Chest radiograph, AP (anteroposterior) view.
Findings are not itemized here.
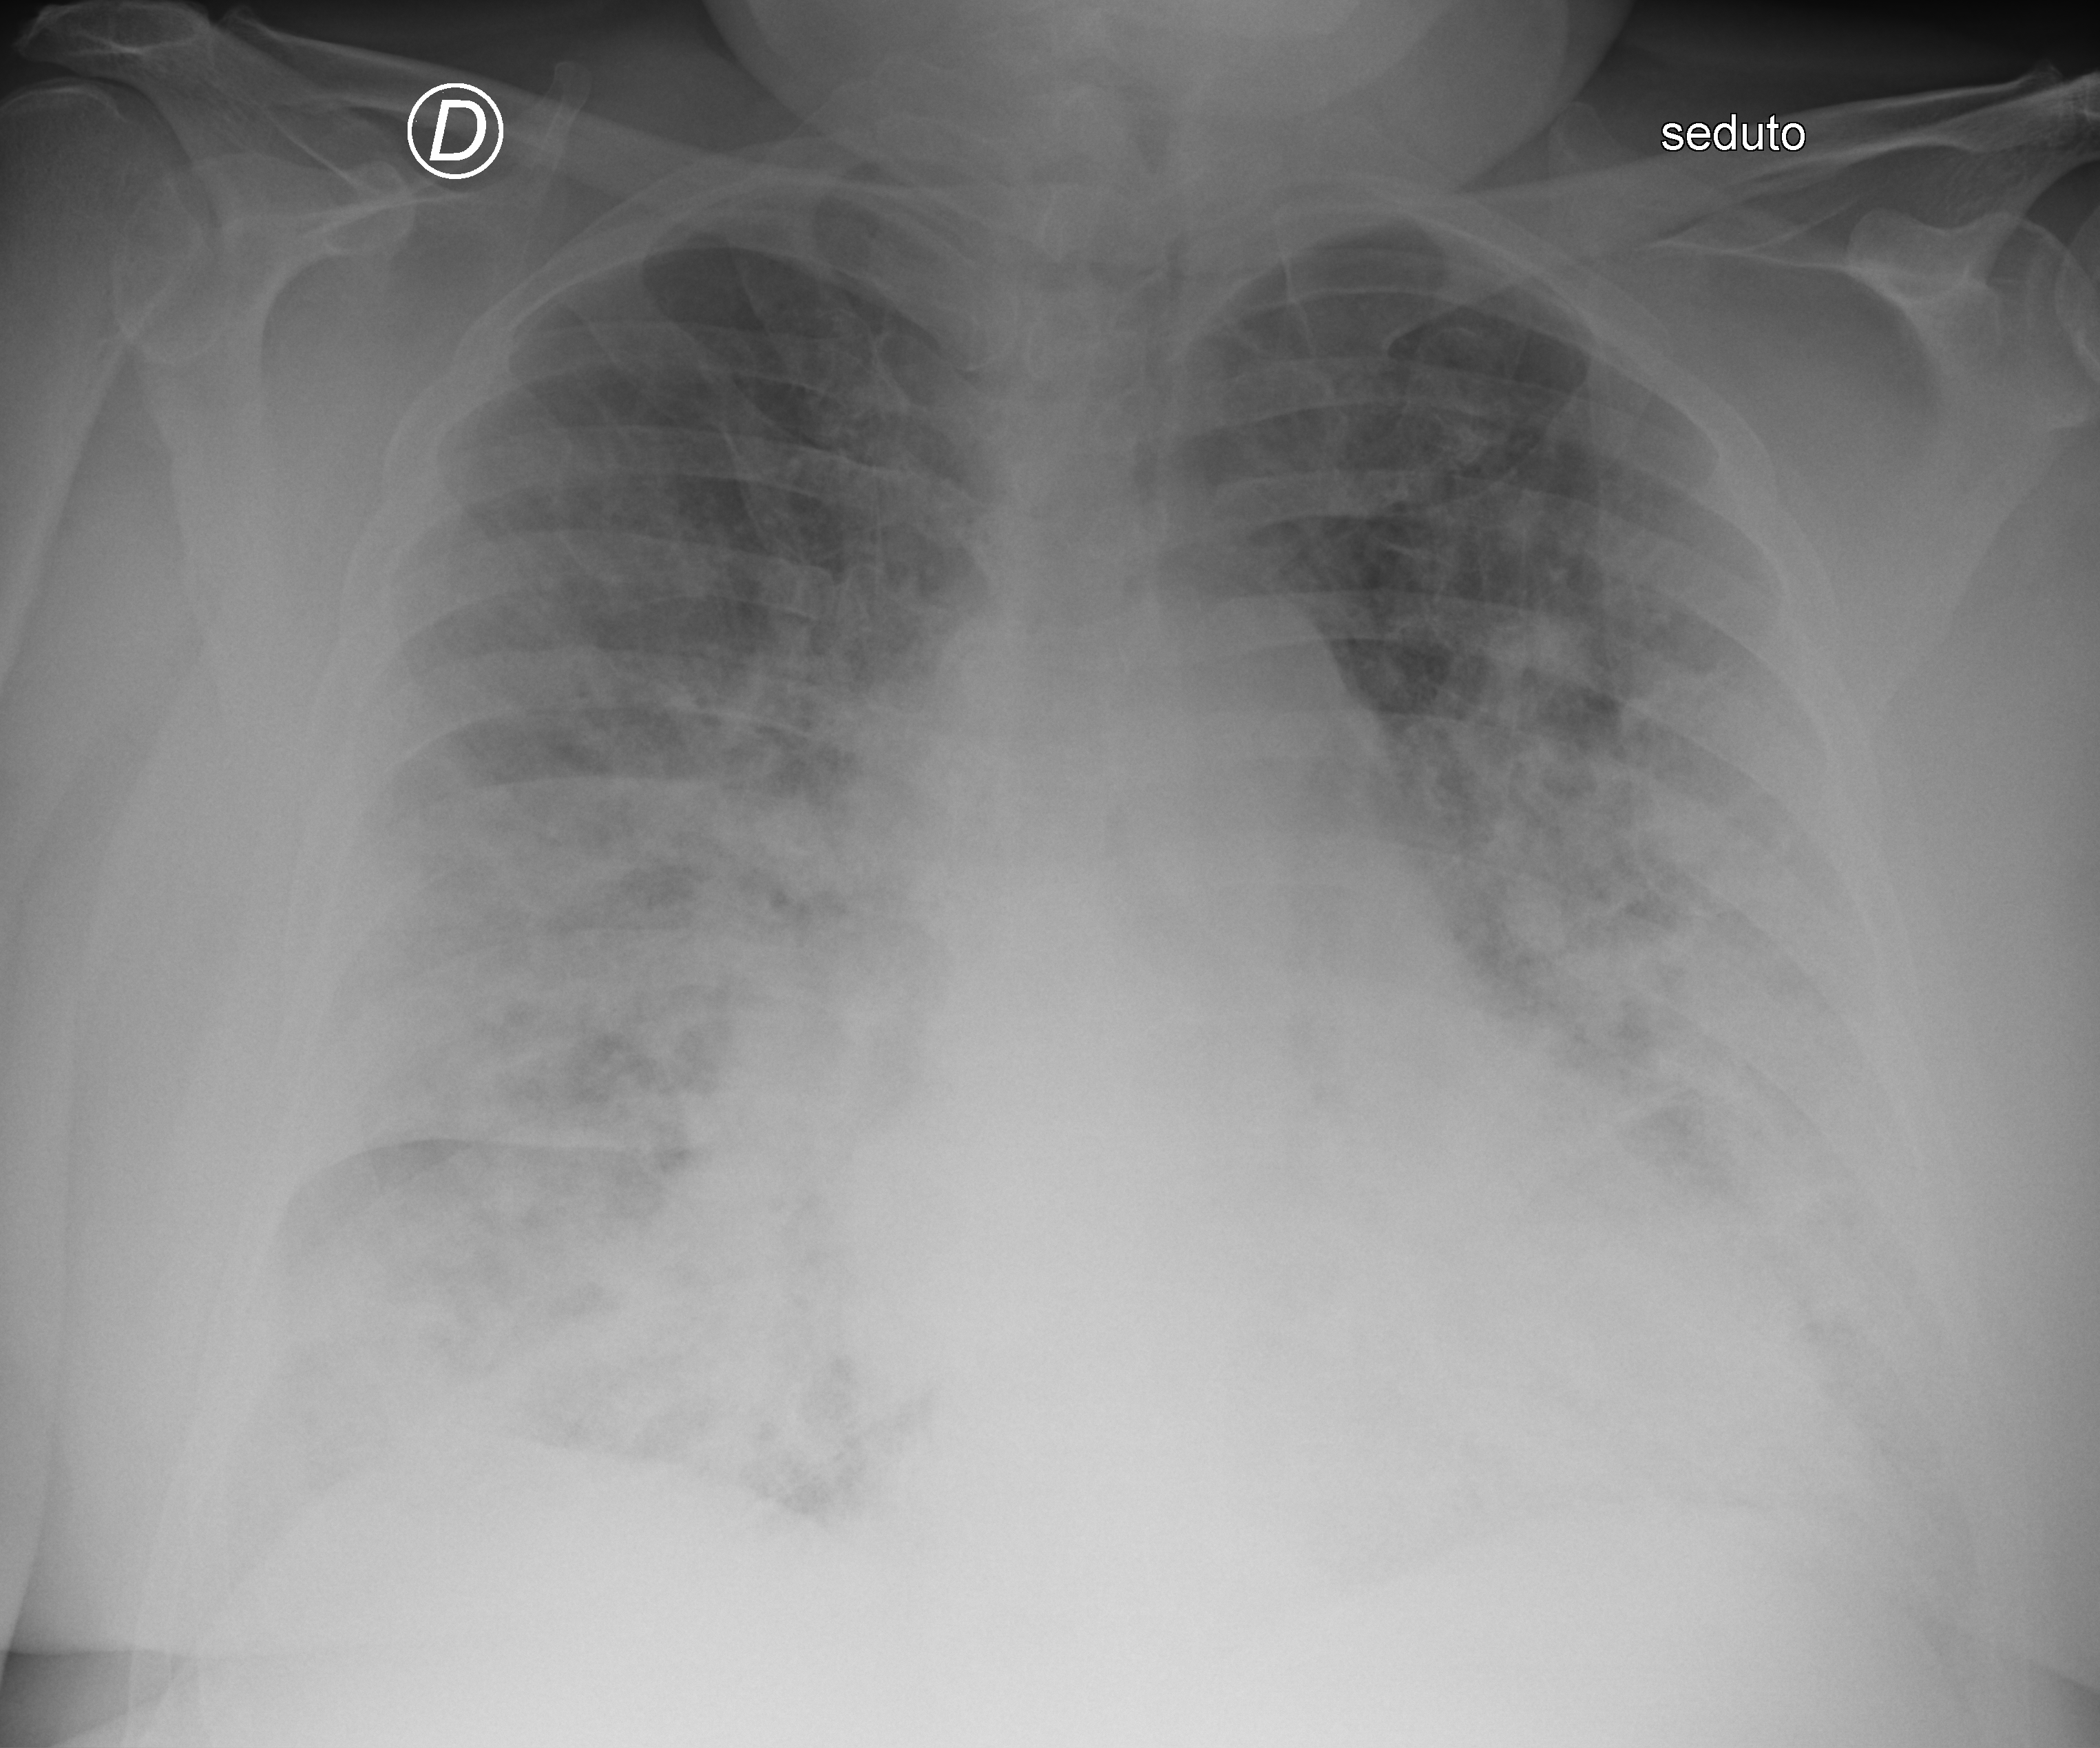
SARS-CoV-2 swab:
Negative.
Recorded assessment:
Radiological finding recorded.